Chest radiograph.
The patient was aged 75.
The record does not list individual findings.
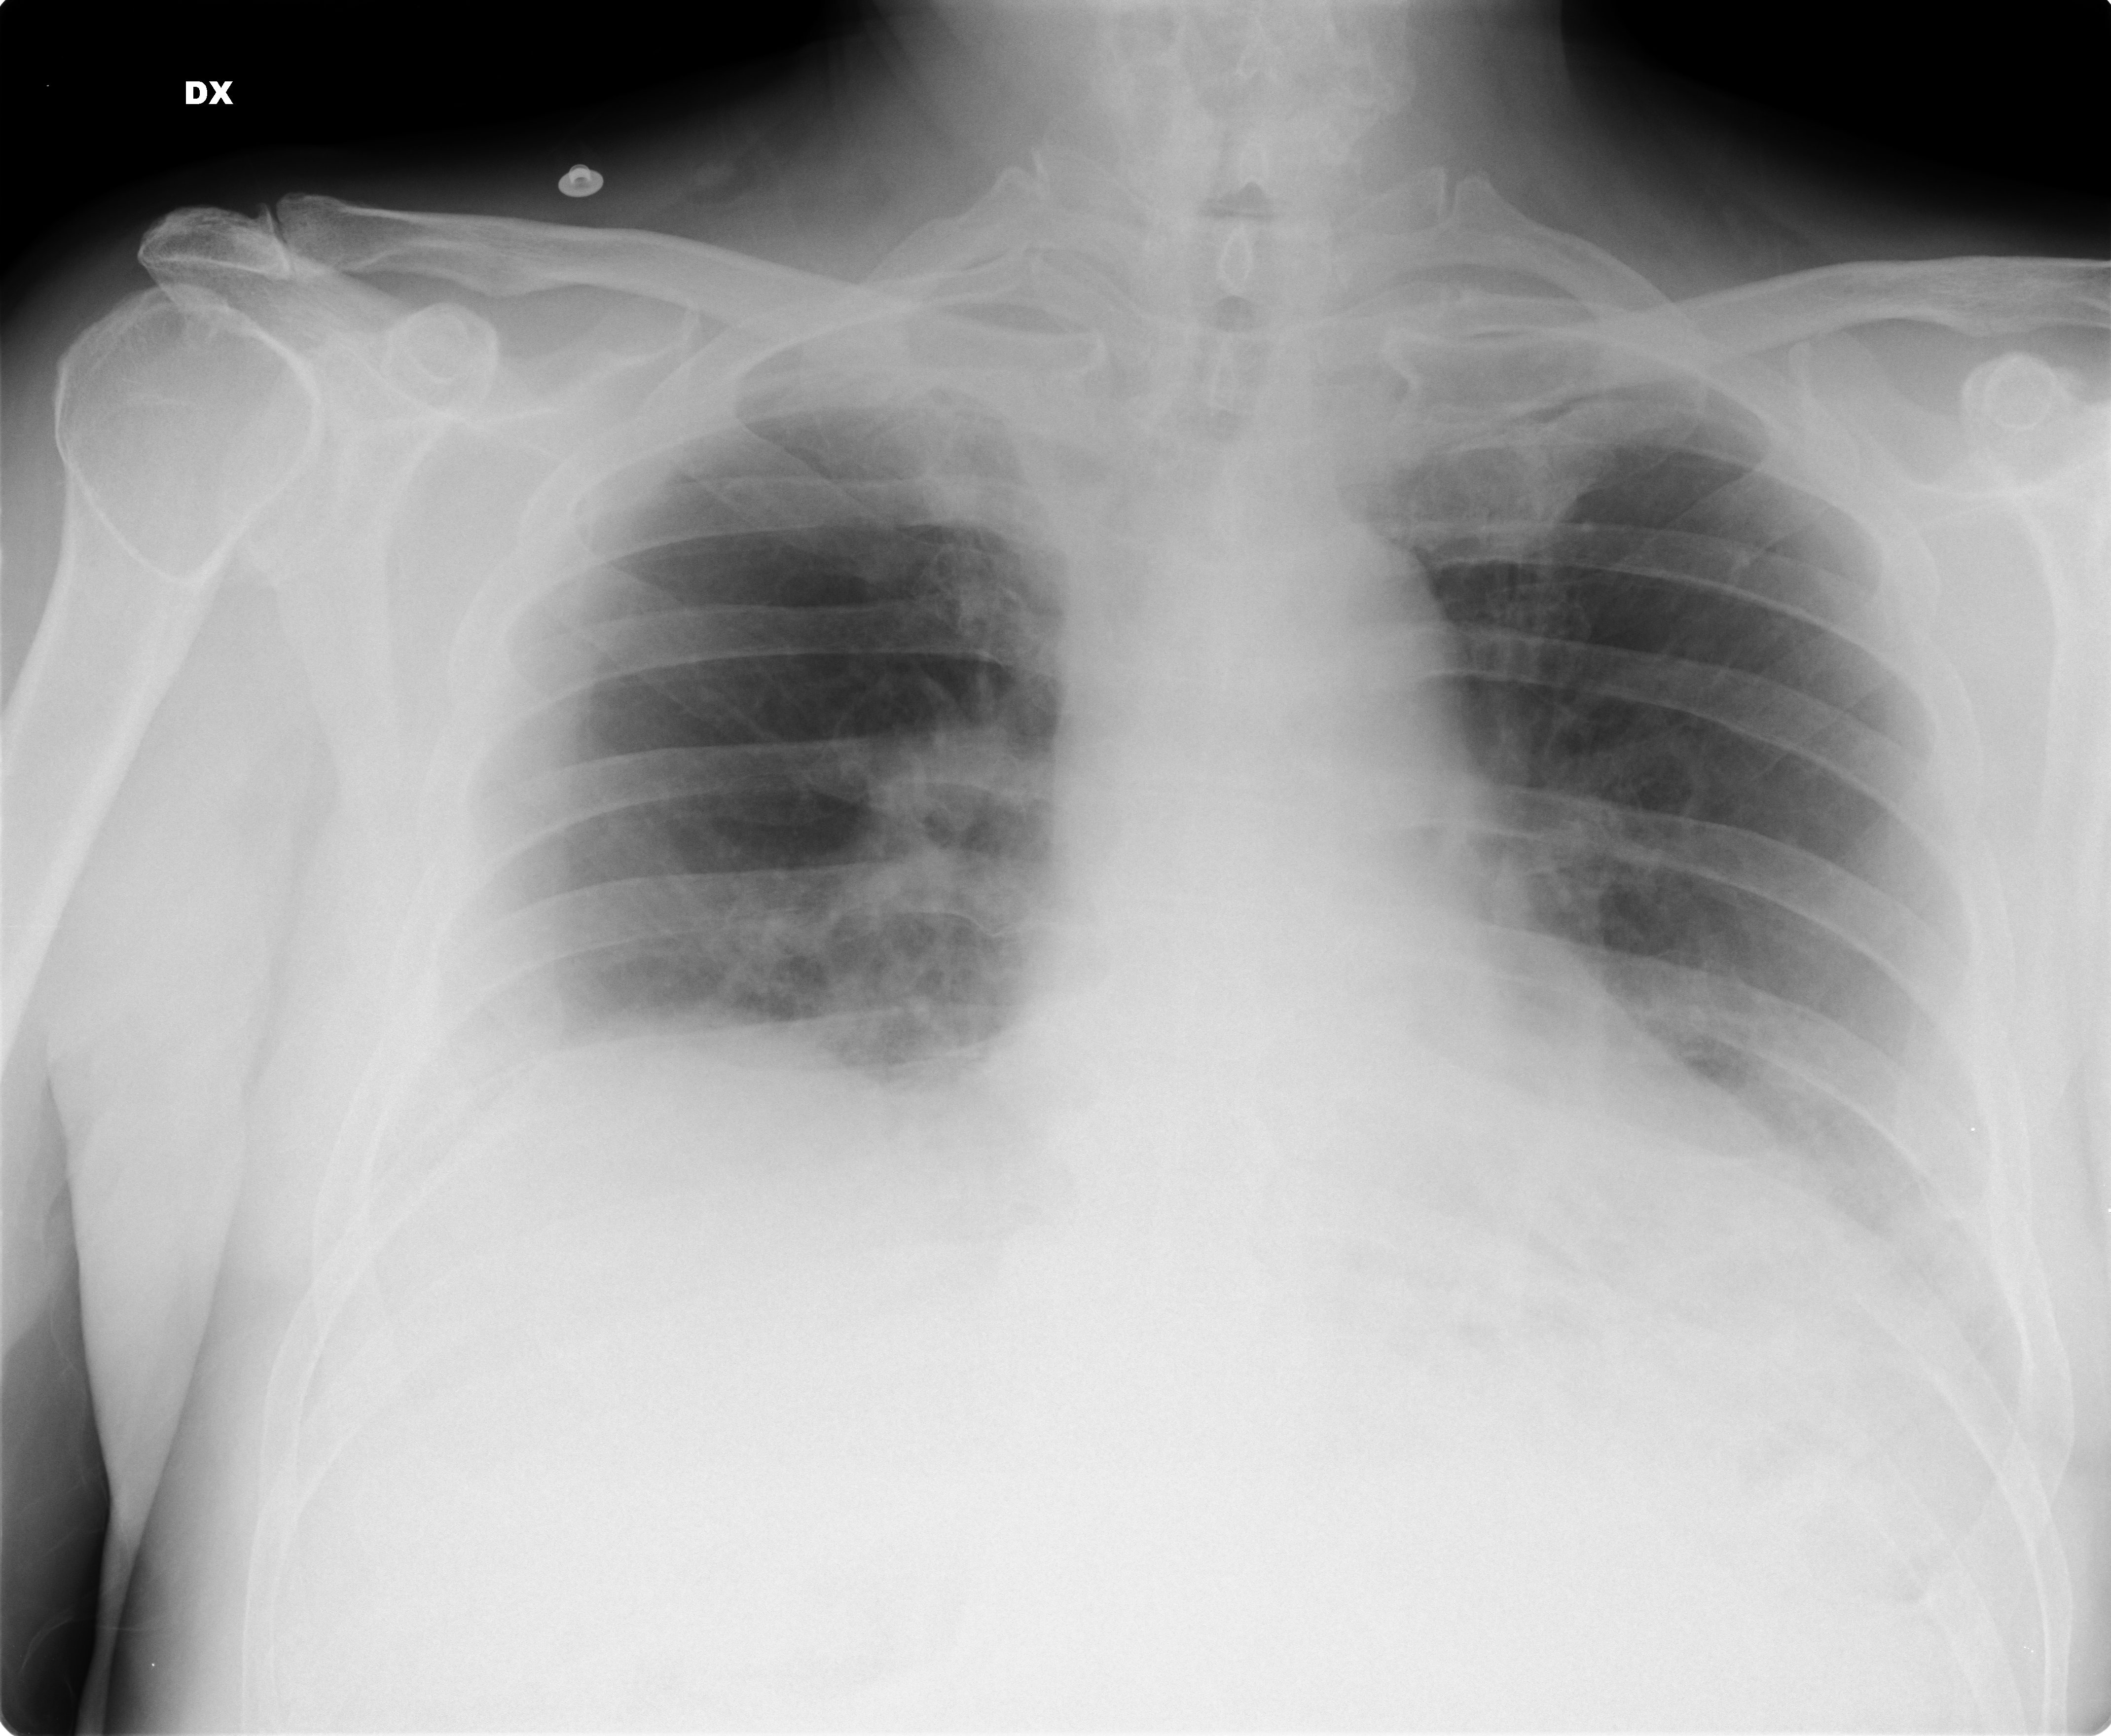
Sex: male
Radiologist review: abnormal (finding recorded)
COVID-19 swab: positive